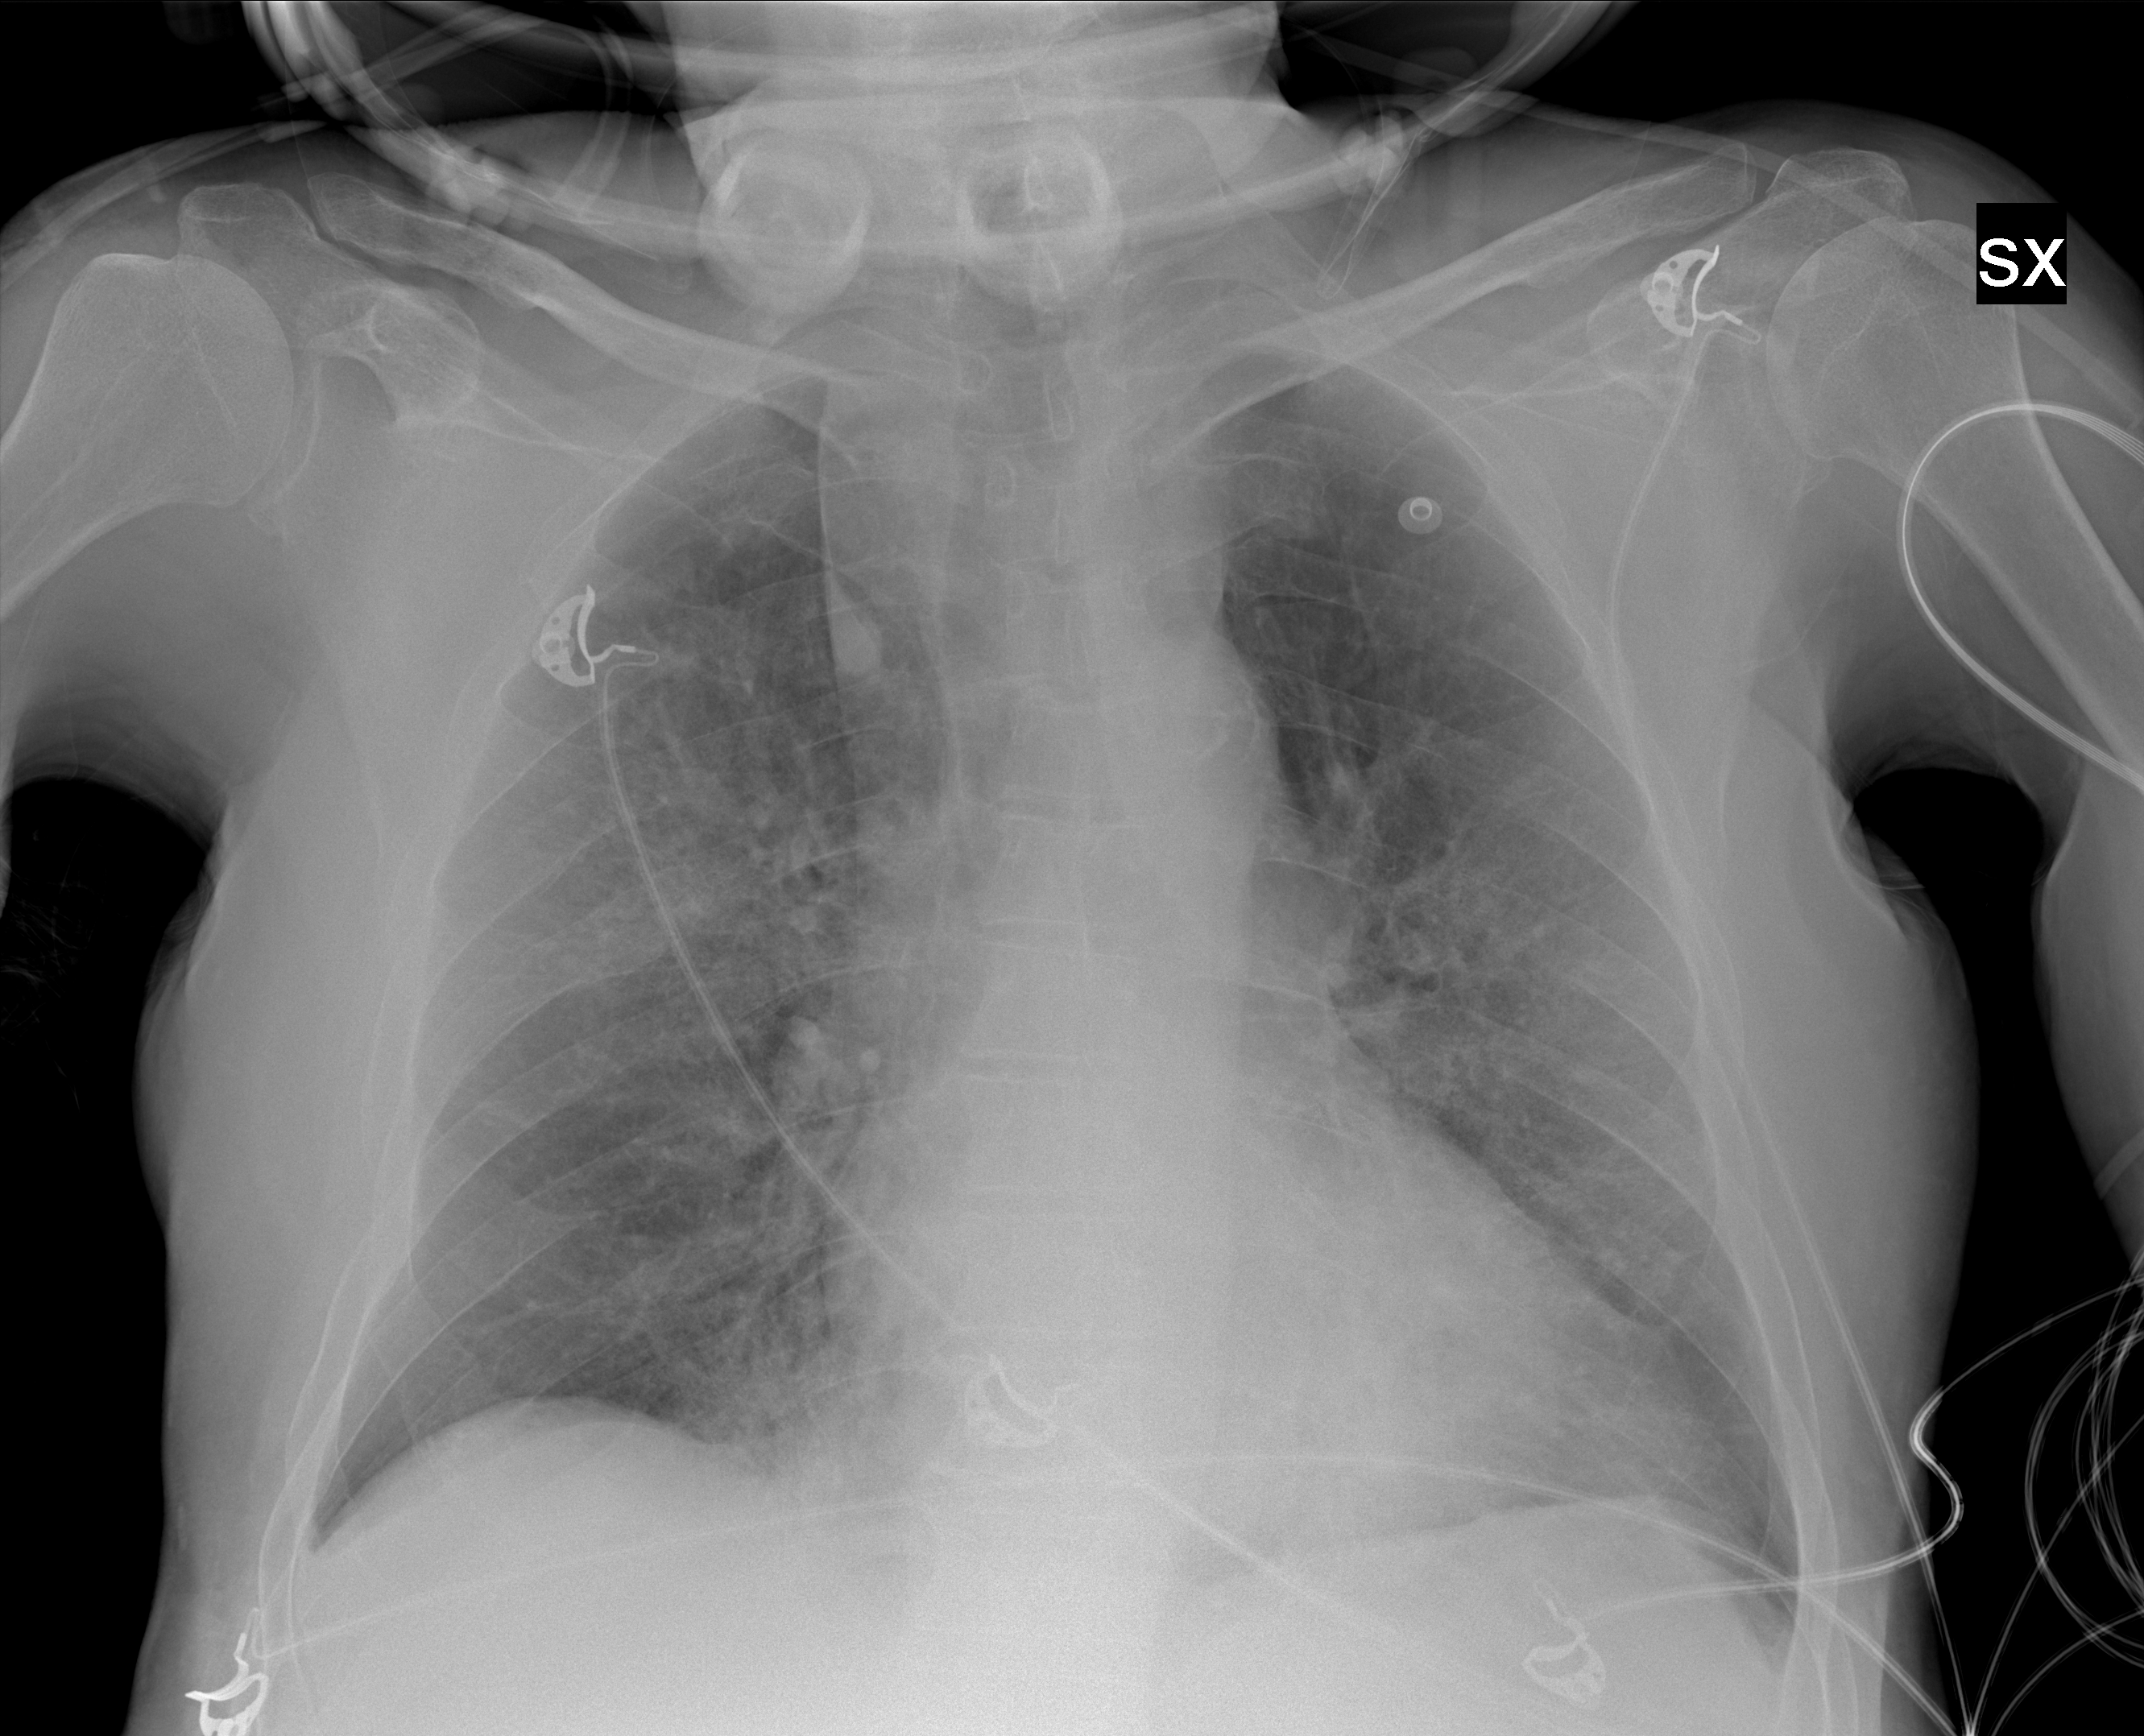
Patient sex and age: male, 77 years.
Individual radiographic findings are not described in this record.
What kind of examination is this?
Chest radiograph, AP view.
The patient tested positive for COVID-19 on a nasopharyngeal swab.
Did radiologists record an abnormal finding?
Yes. On radiologist review, at least one radiological finding was present.